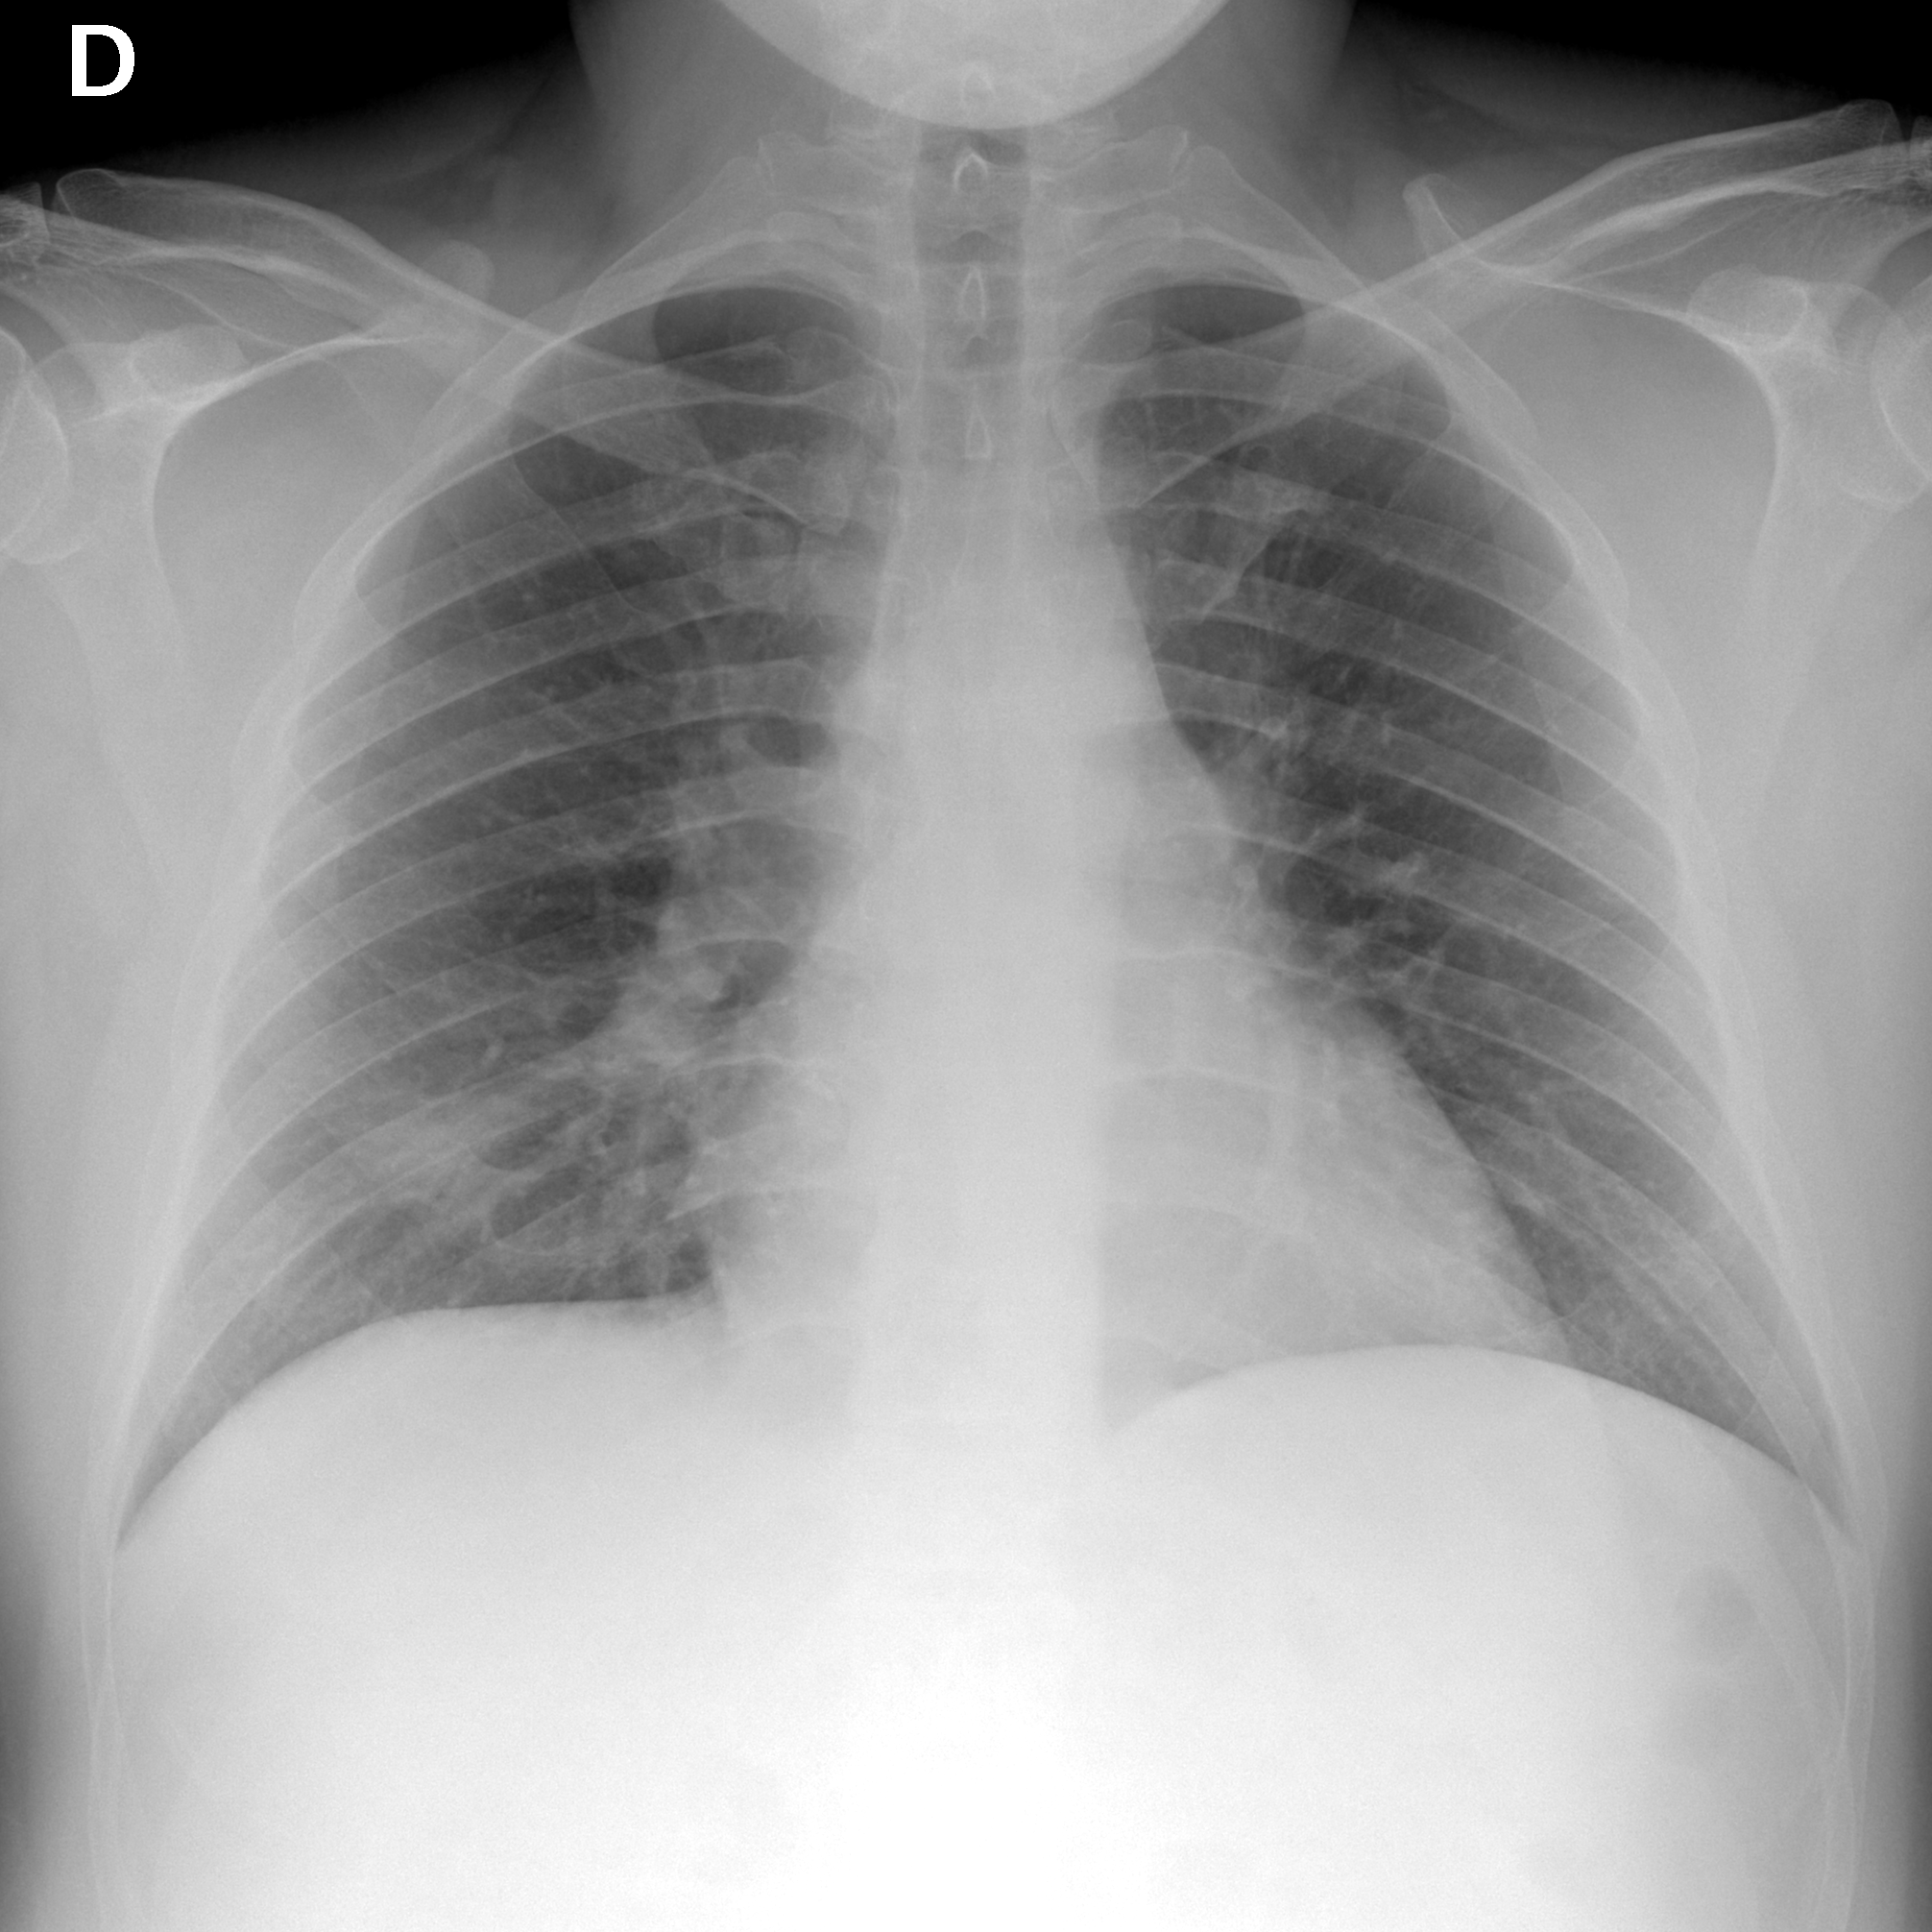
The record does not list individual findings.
Plain film of the chest.
SARS-CoV-2 swab:
Positive (virus detected).